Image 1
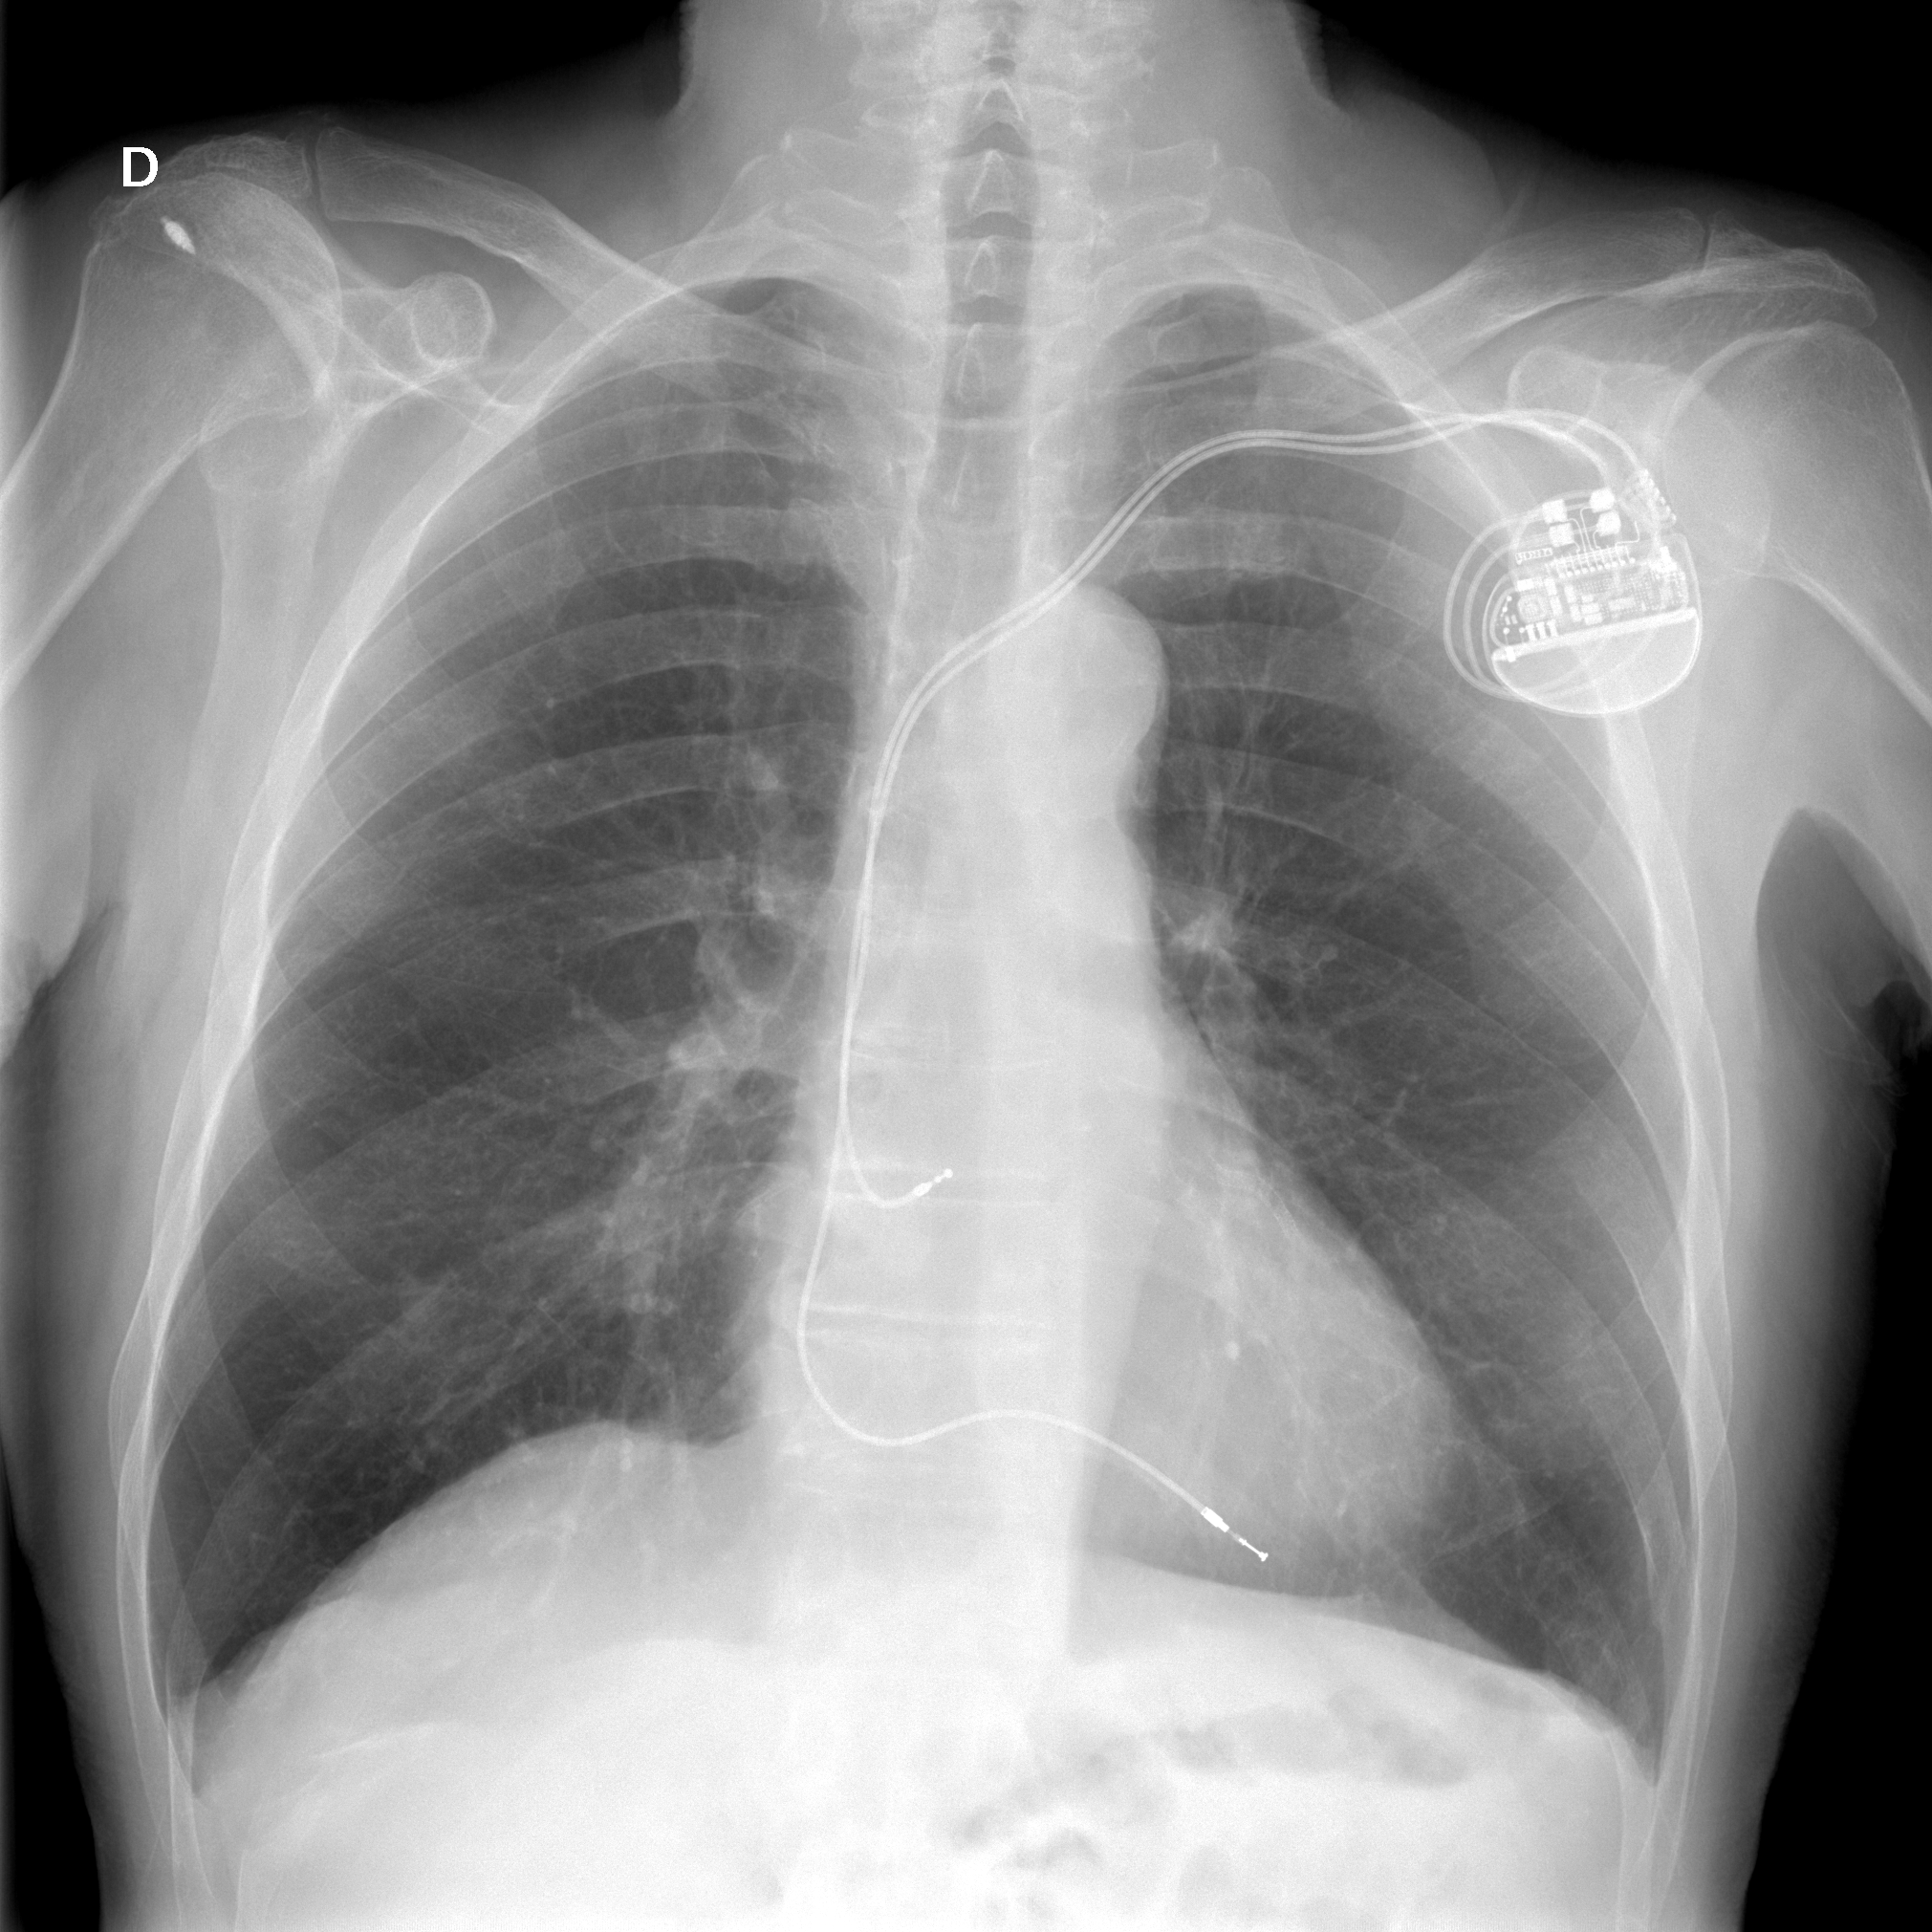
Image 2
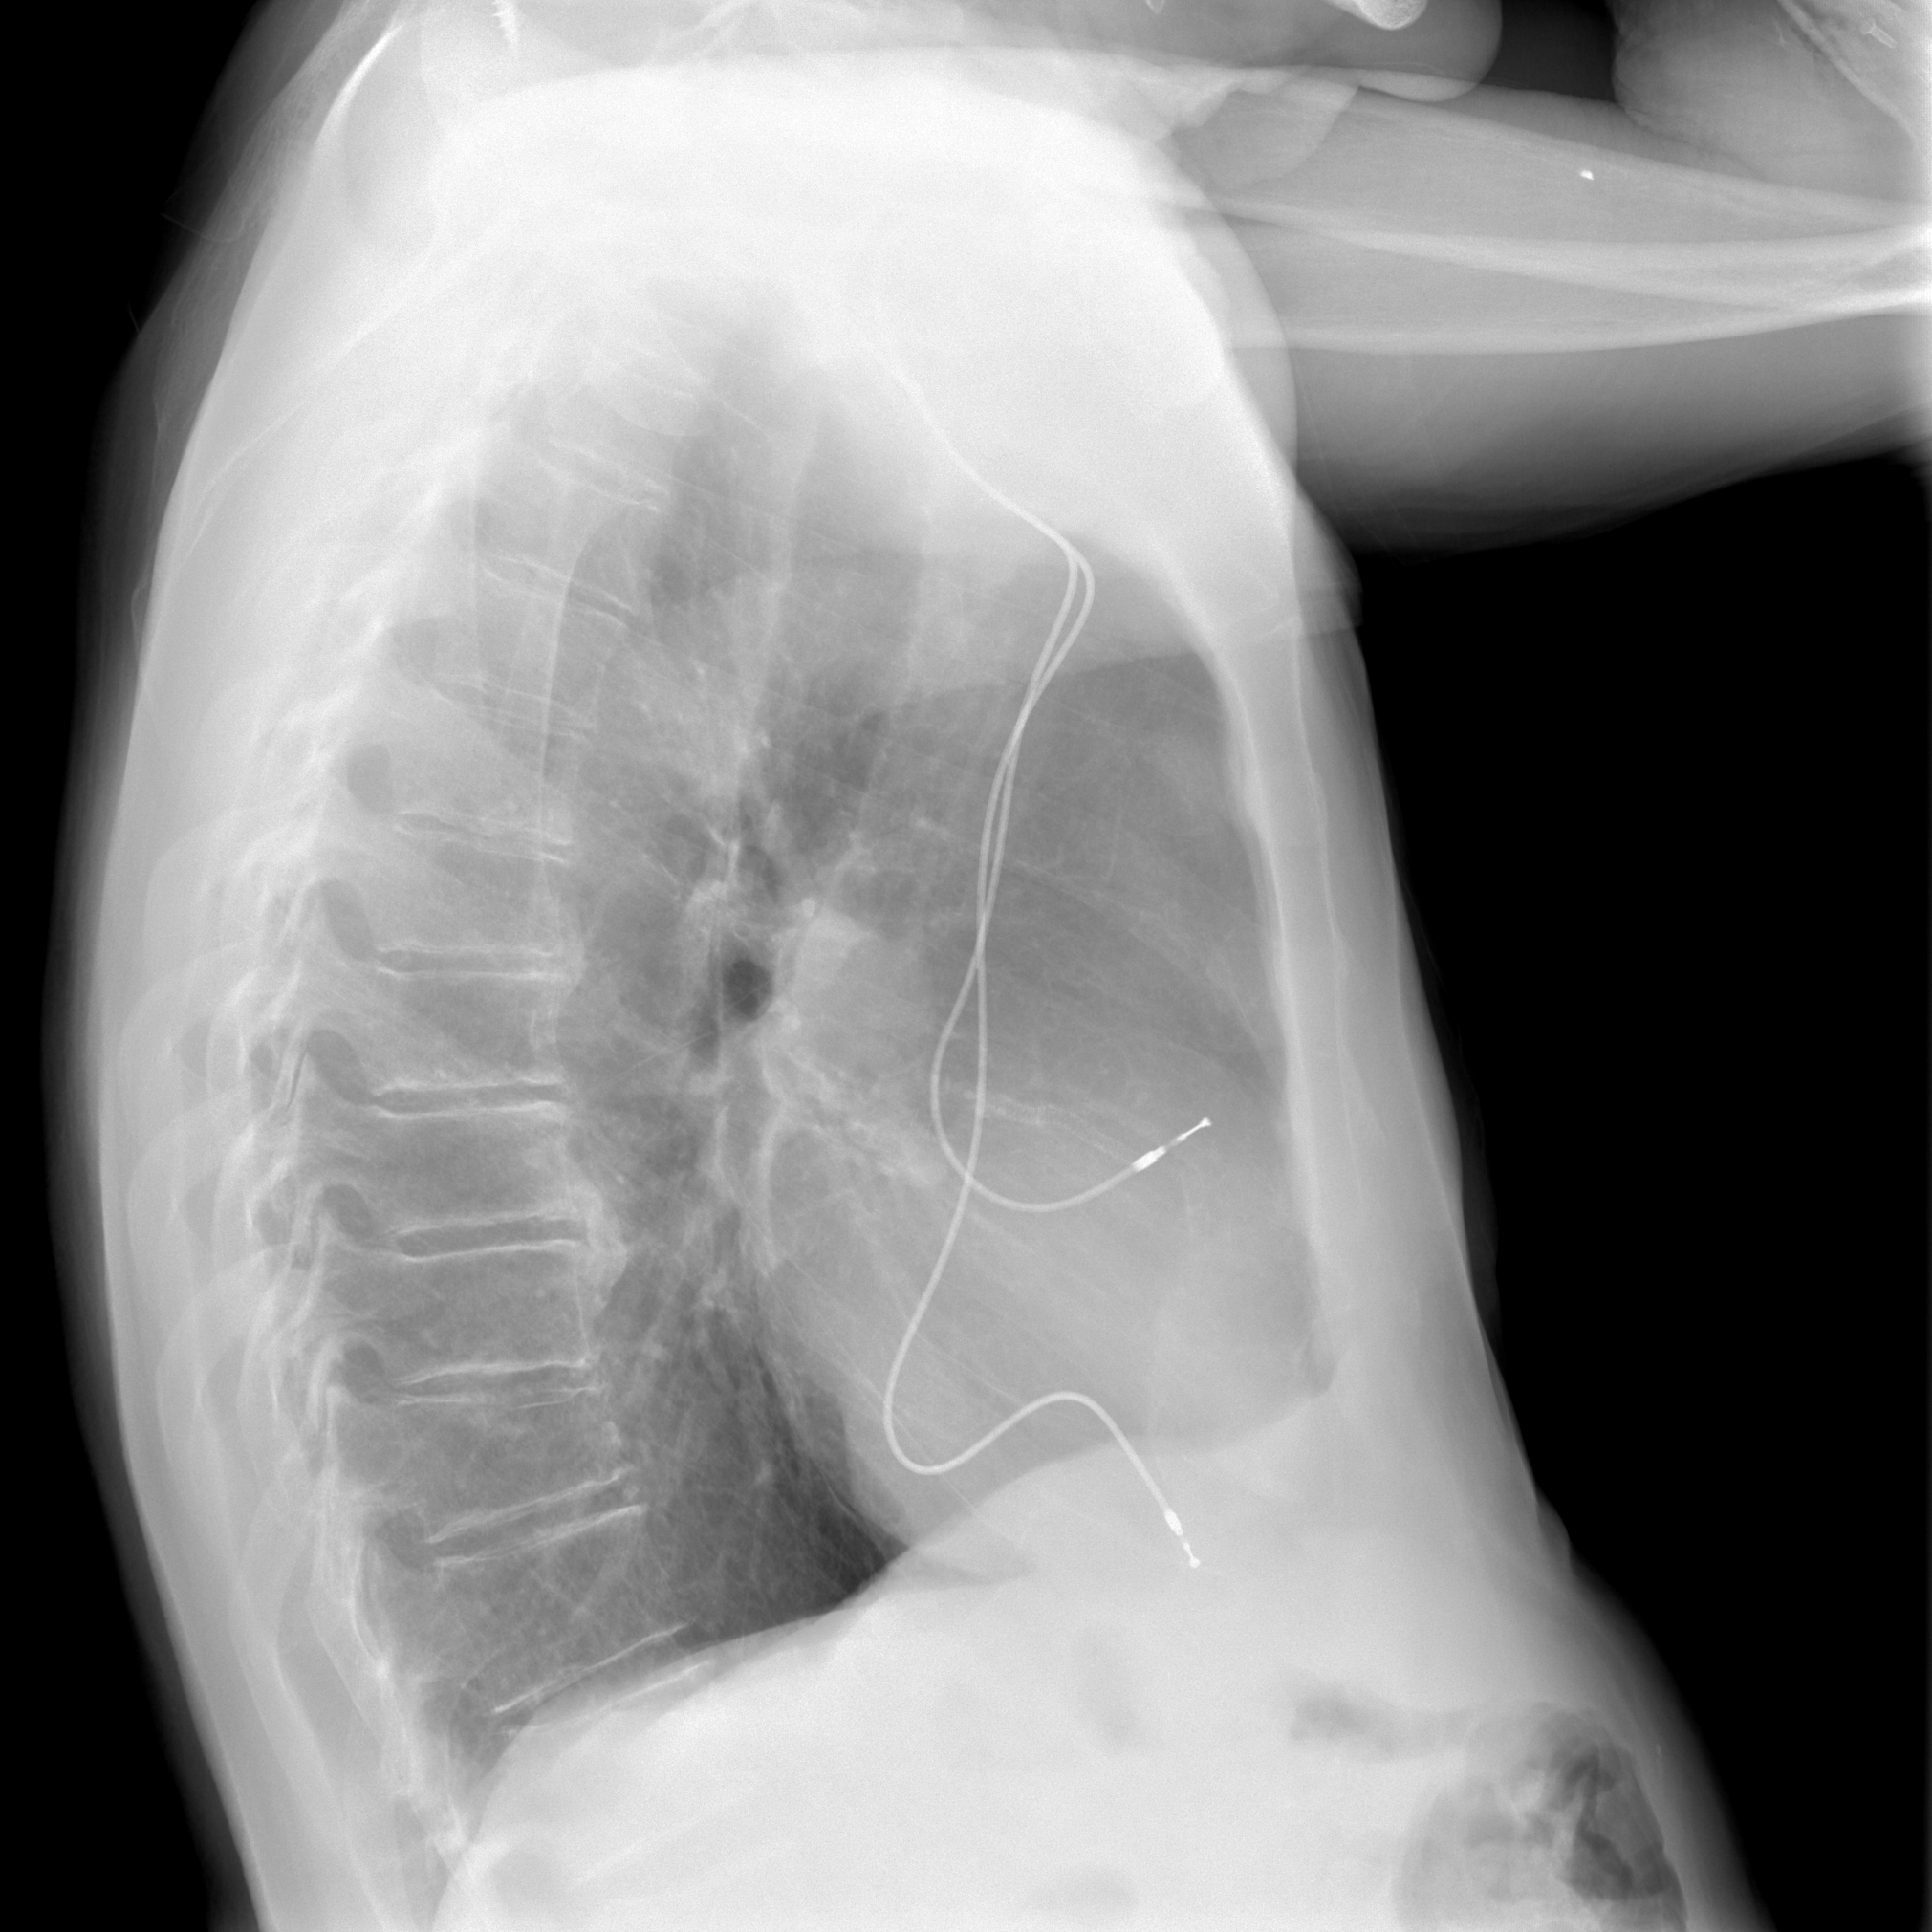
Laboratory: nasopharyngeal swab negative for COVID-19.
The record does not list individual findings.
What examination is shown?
Examination: chest radiography. Views: PA (Image 1), lateral (Image 2).
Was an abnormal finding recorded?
Yes. The examination was classed as showing a radiological finding.